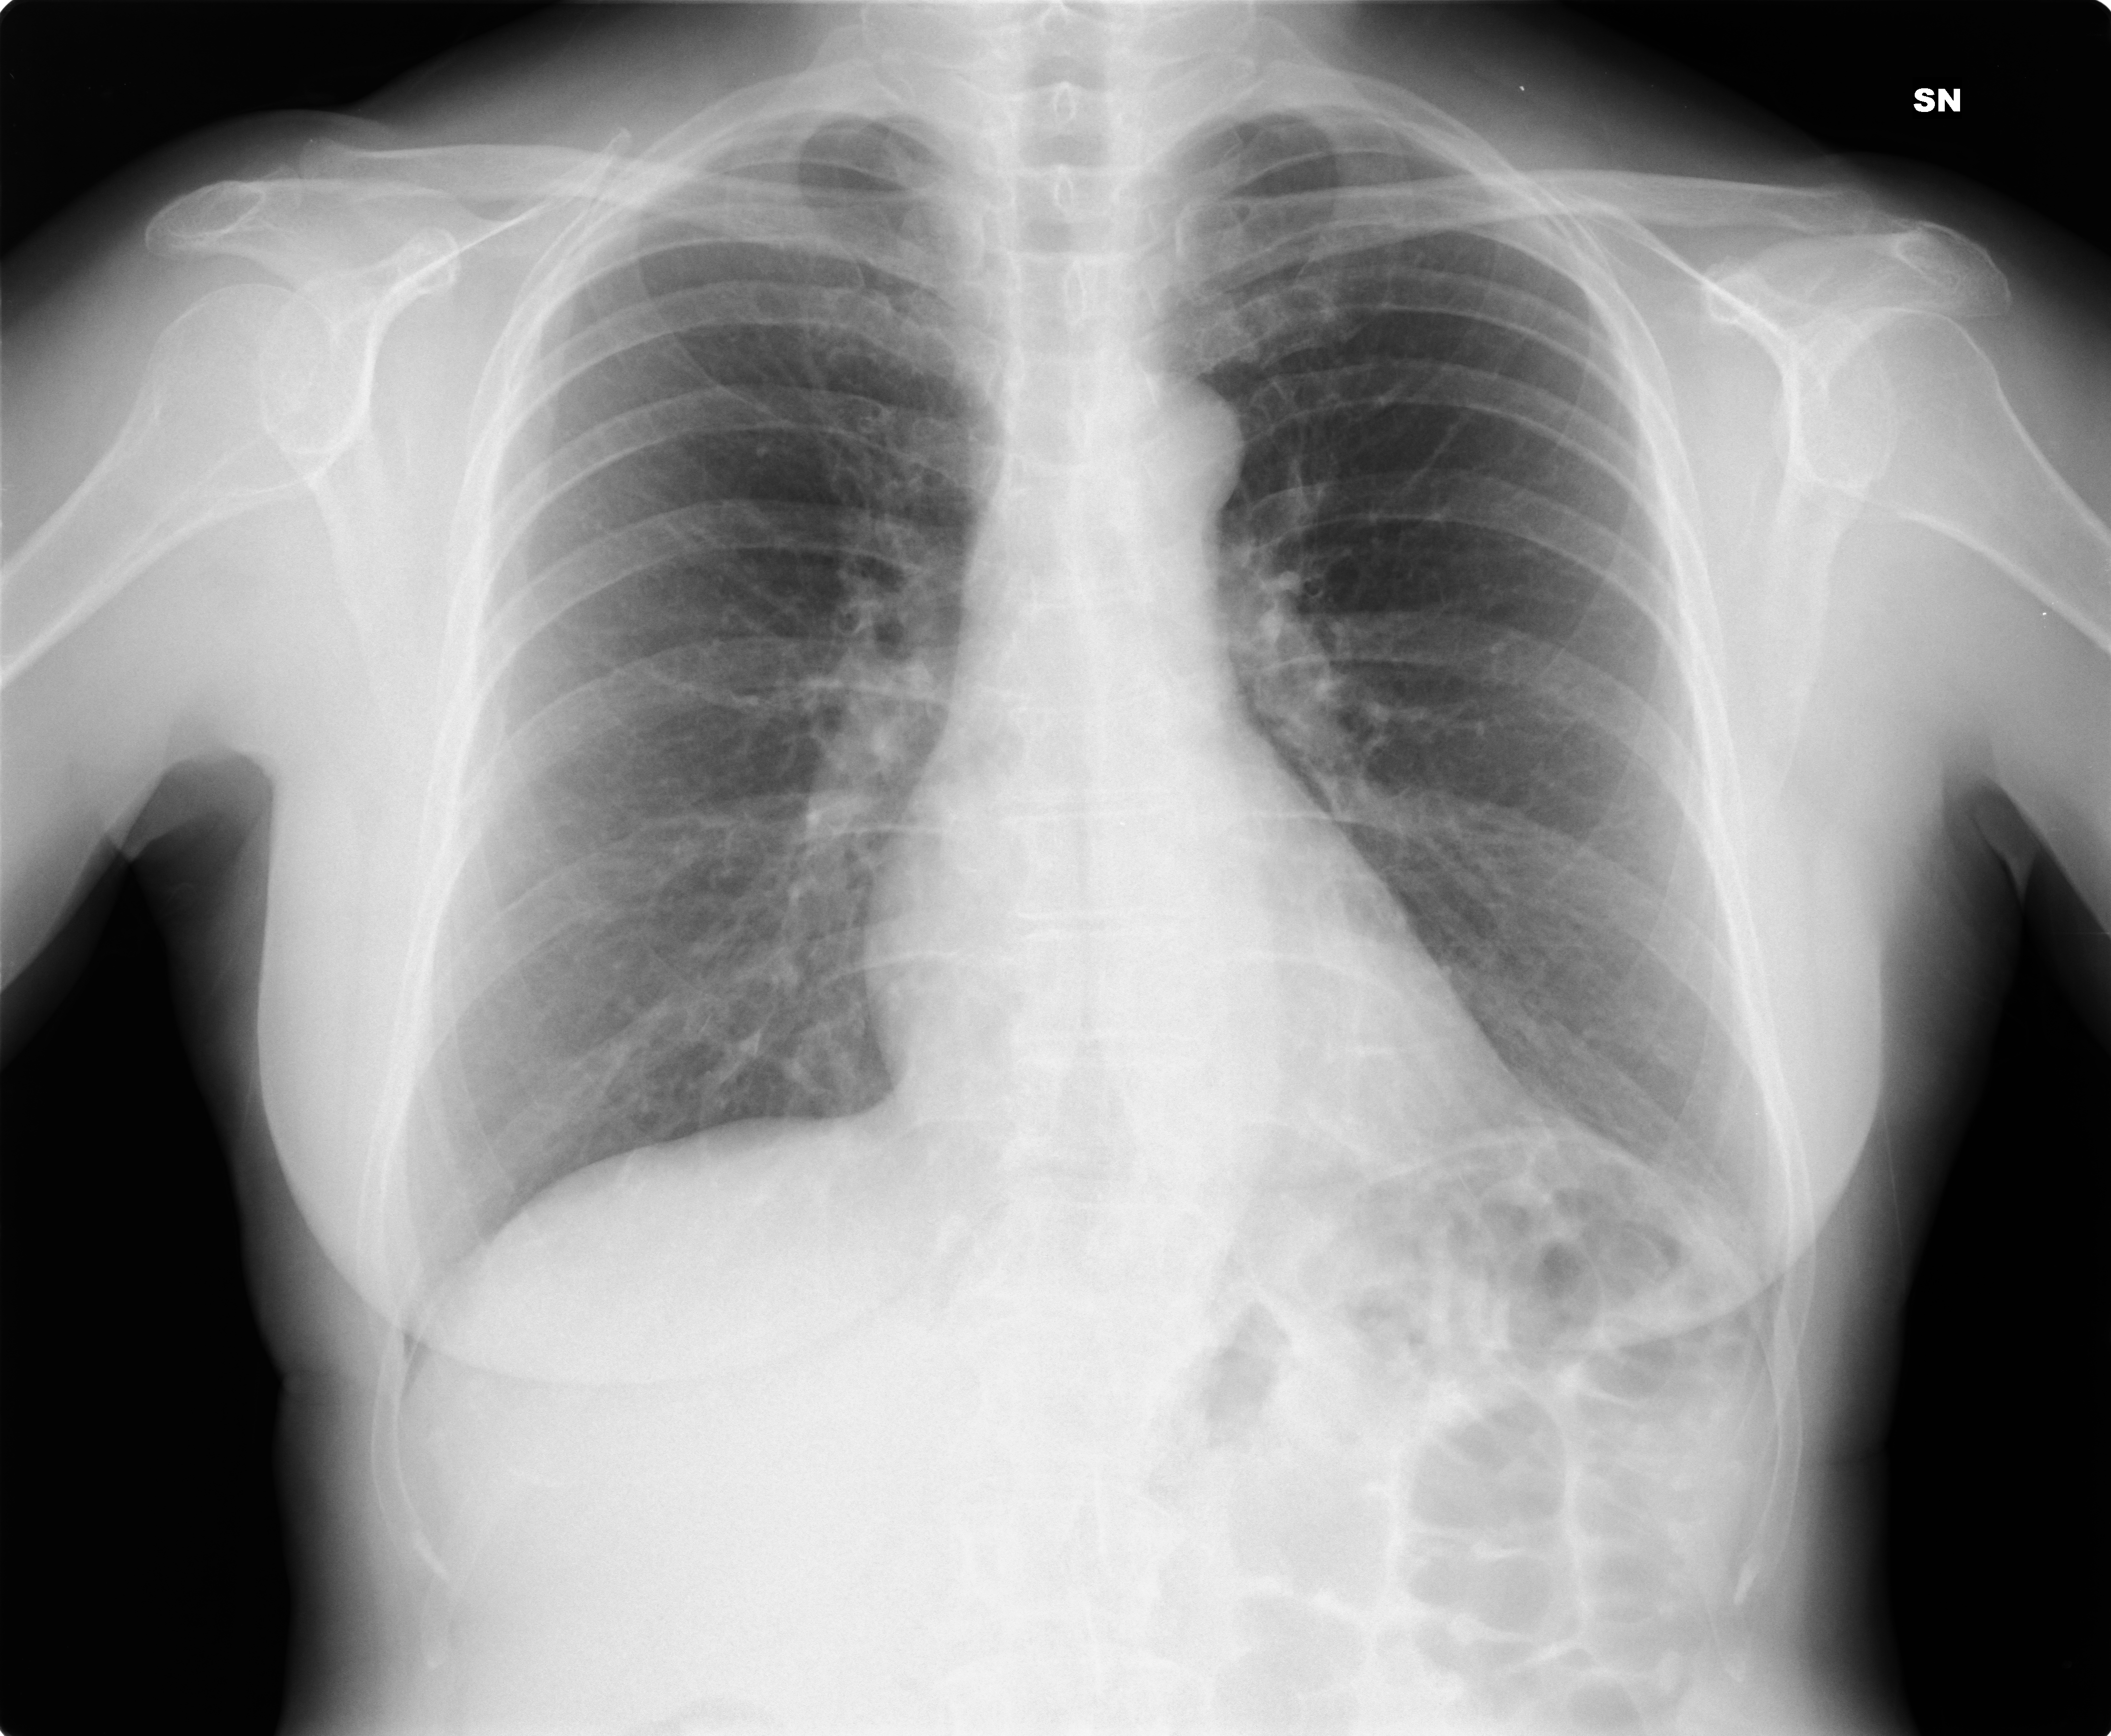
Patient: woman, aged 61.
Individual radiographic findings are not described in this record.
Chest X-ray (CXR).
LABORATORY (SARS-CoV-2, nasopharyngeal swab):
Negative.
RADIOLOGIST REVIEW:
No apparent lung finding recorded.